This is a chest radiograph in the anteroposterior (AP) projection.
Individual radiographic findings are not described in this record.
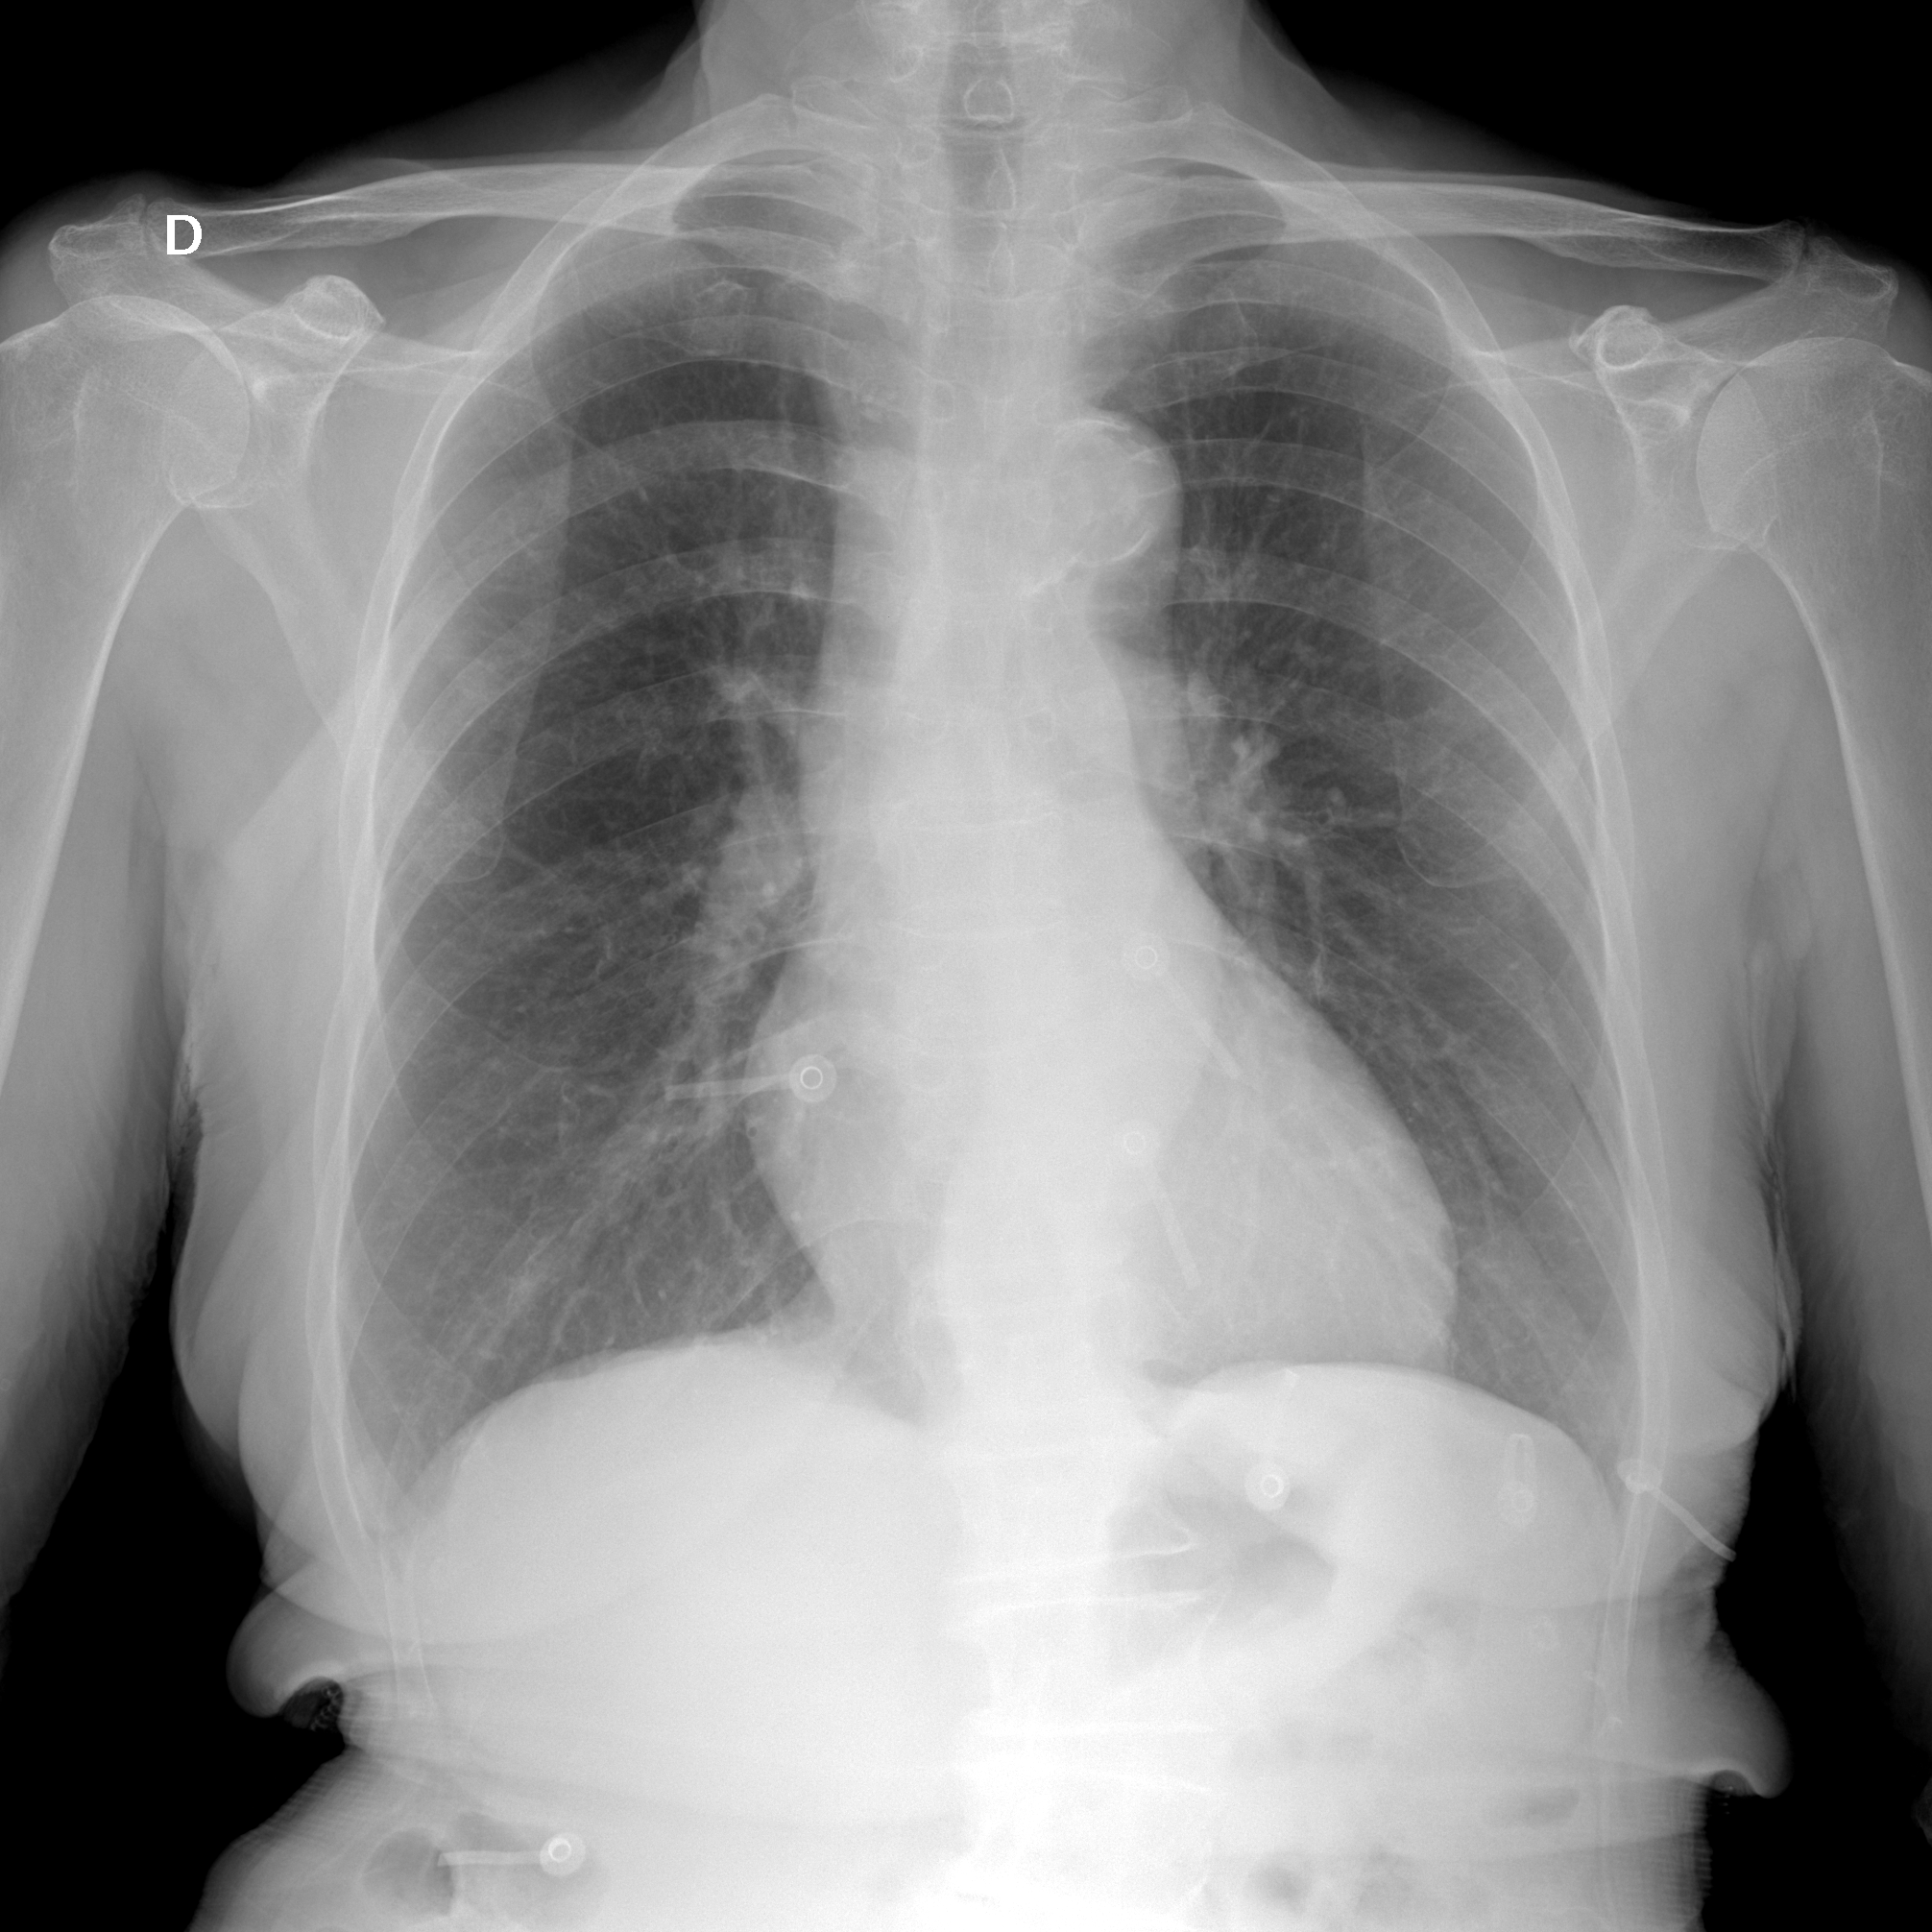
LABORATORY (SARS-CoV-2, nasopharyngeal swab):
Negative (virus not detected).
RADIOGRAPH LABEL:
No apparent lung abnormality.